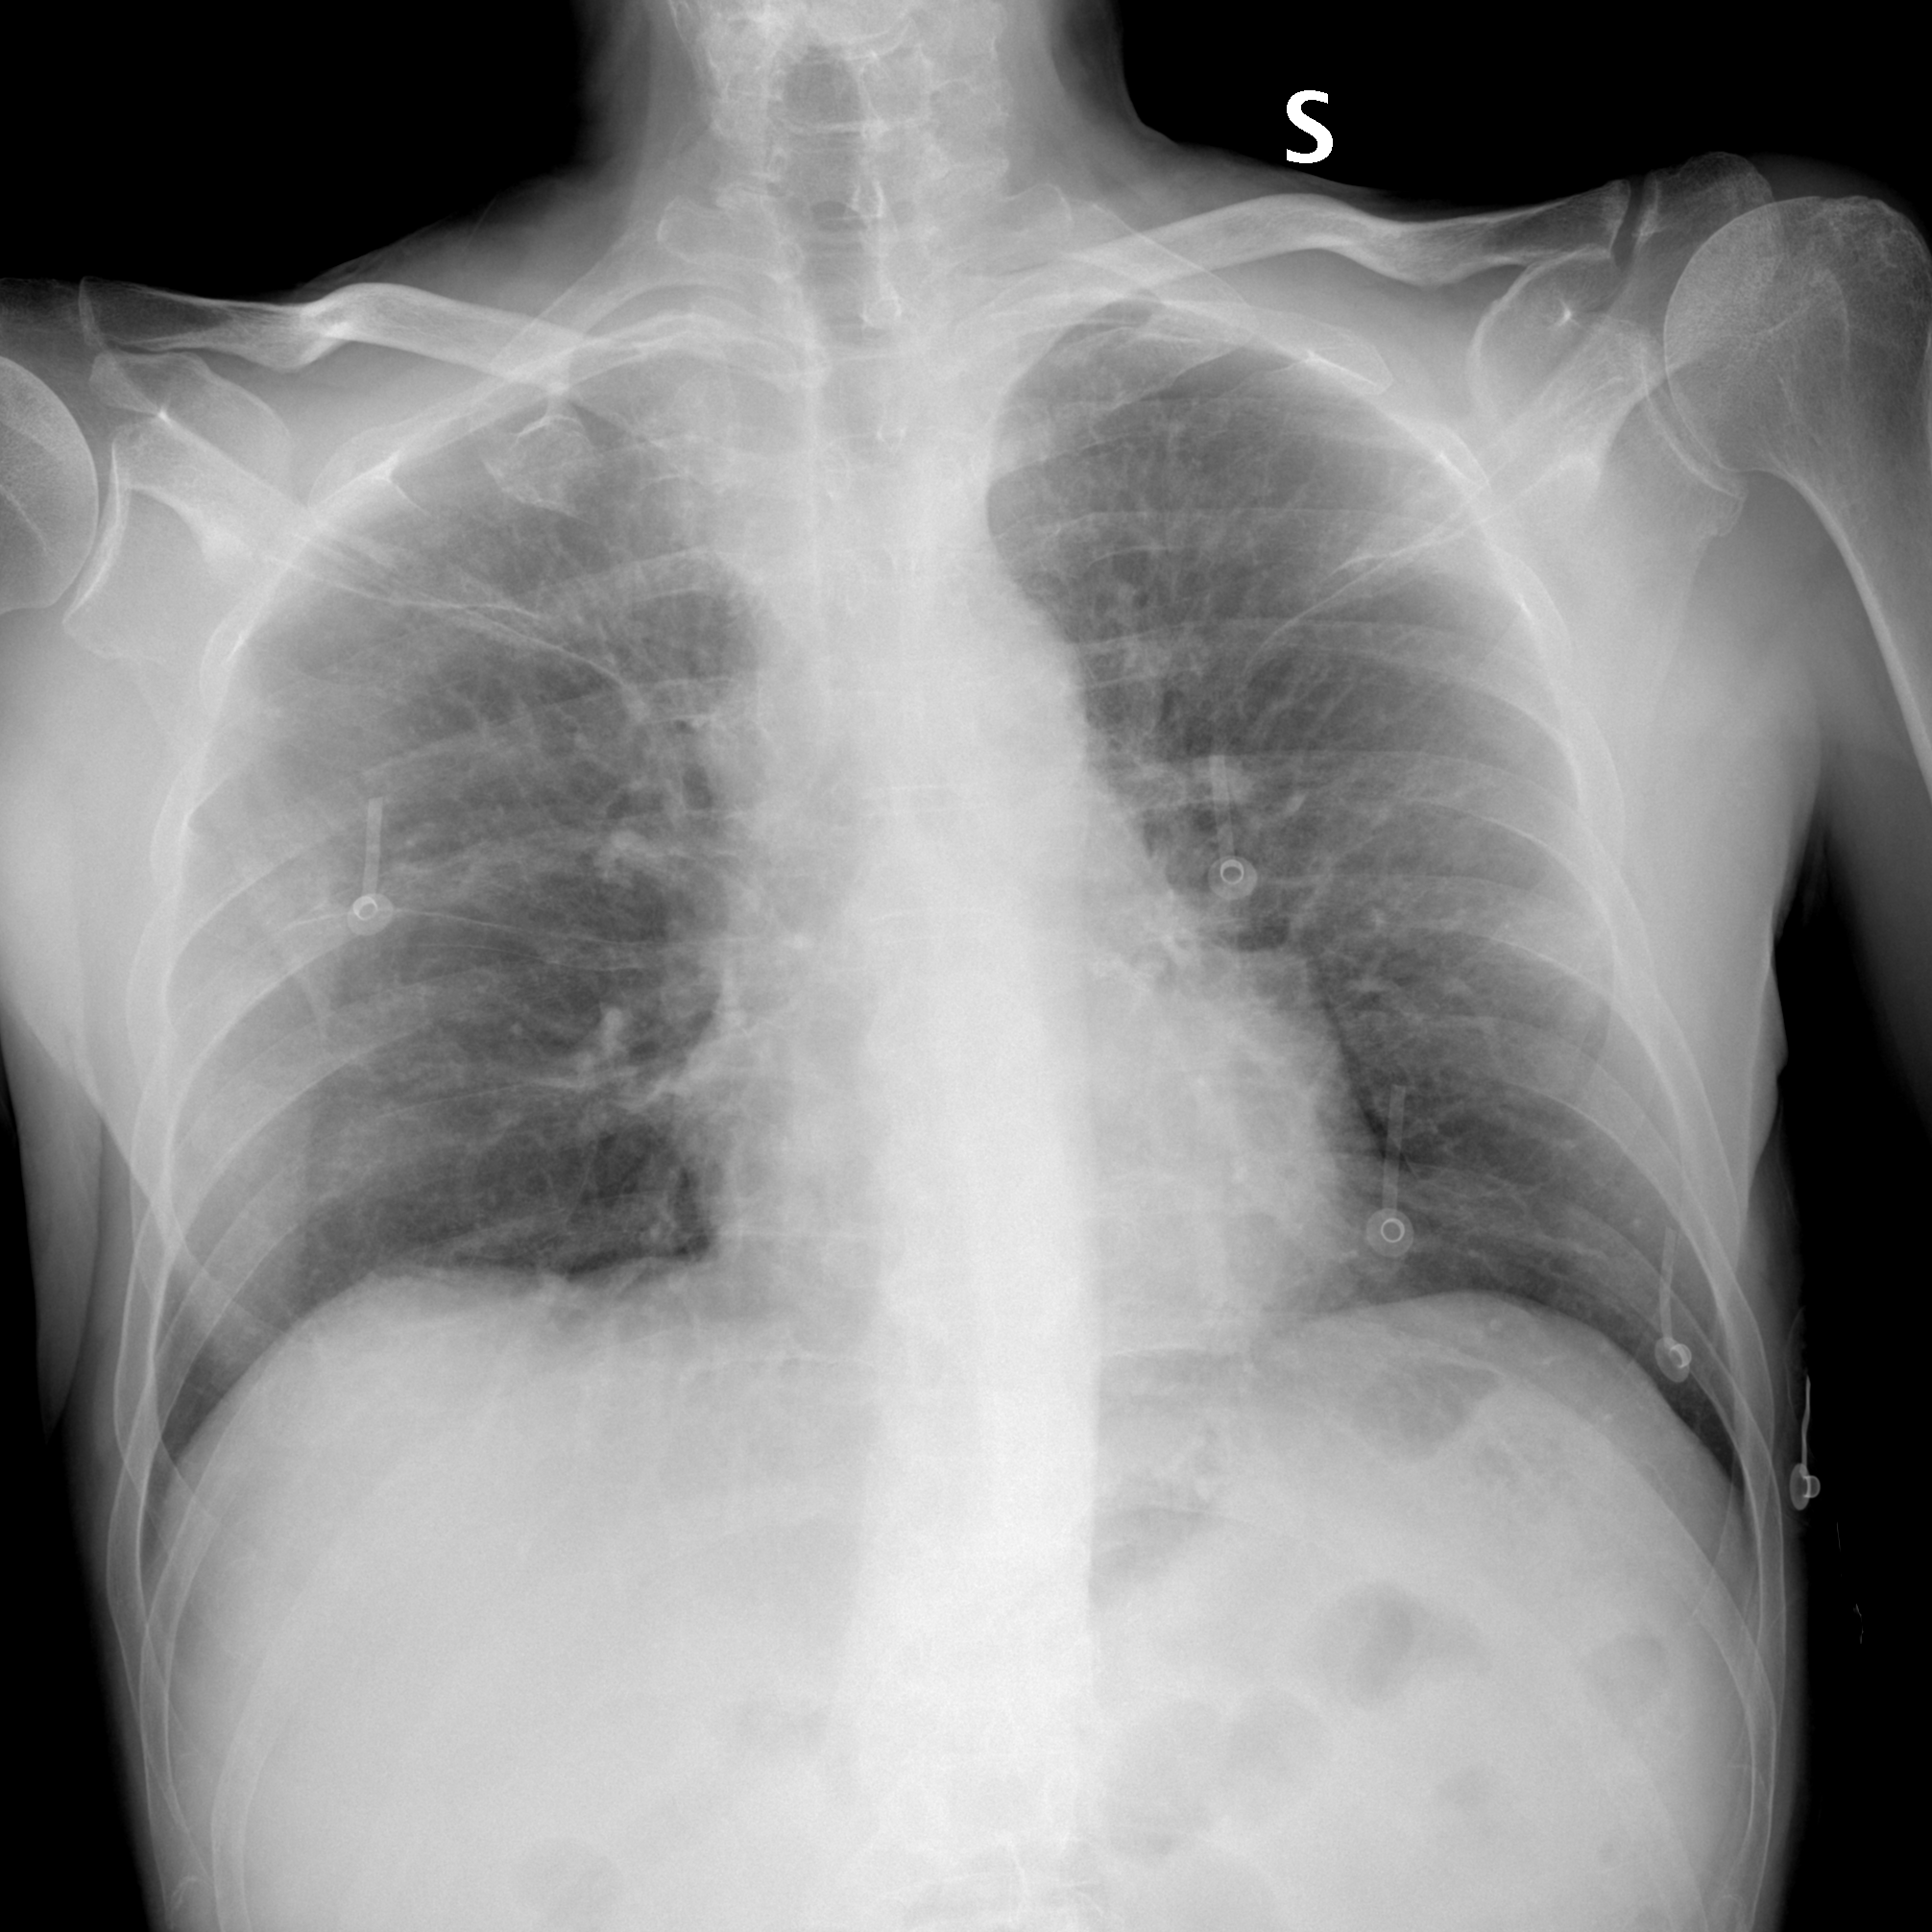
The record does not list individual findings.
Radiograph of the thorax, AP projection.
A nasopharyngeal swab confirmed SARS-CoV-2 infection in this patient.